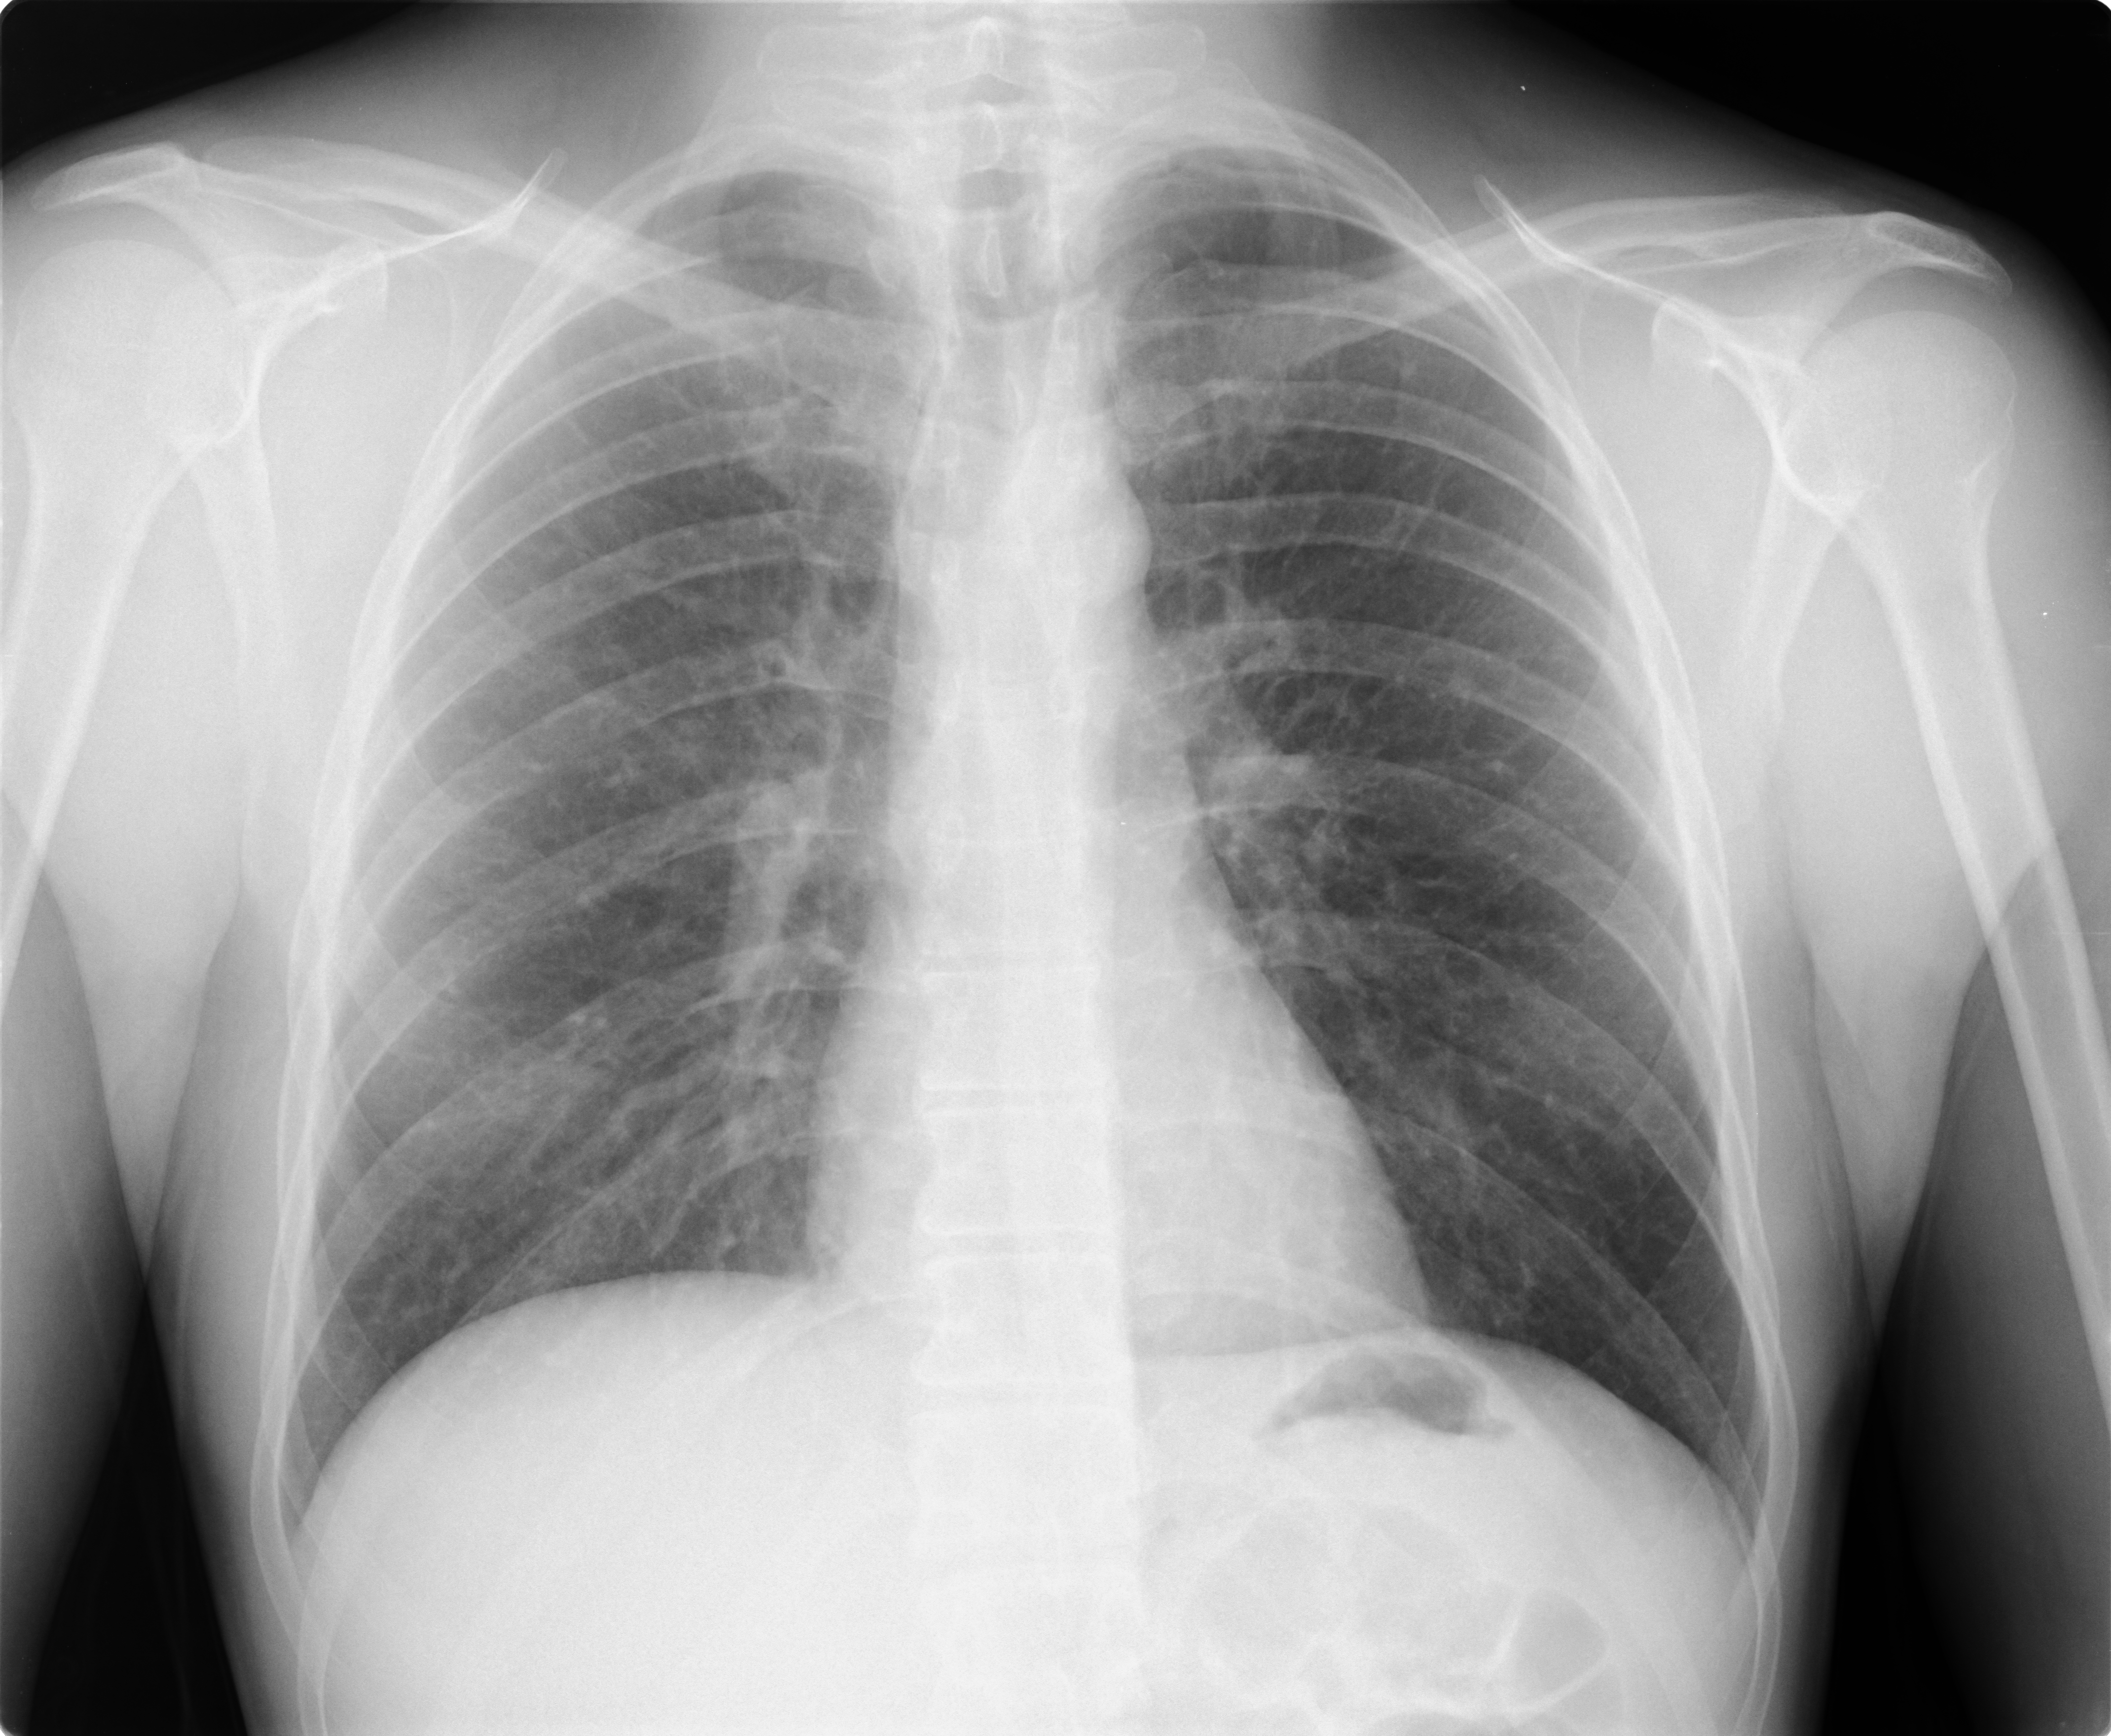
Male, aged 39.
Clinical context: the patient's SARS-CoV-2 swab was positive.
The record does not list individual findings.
Chest radiograph.
On radiologist review, no apparent lung pathology was seen.